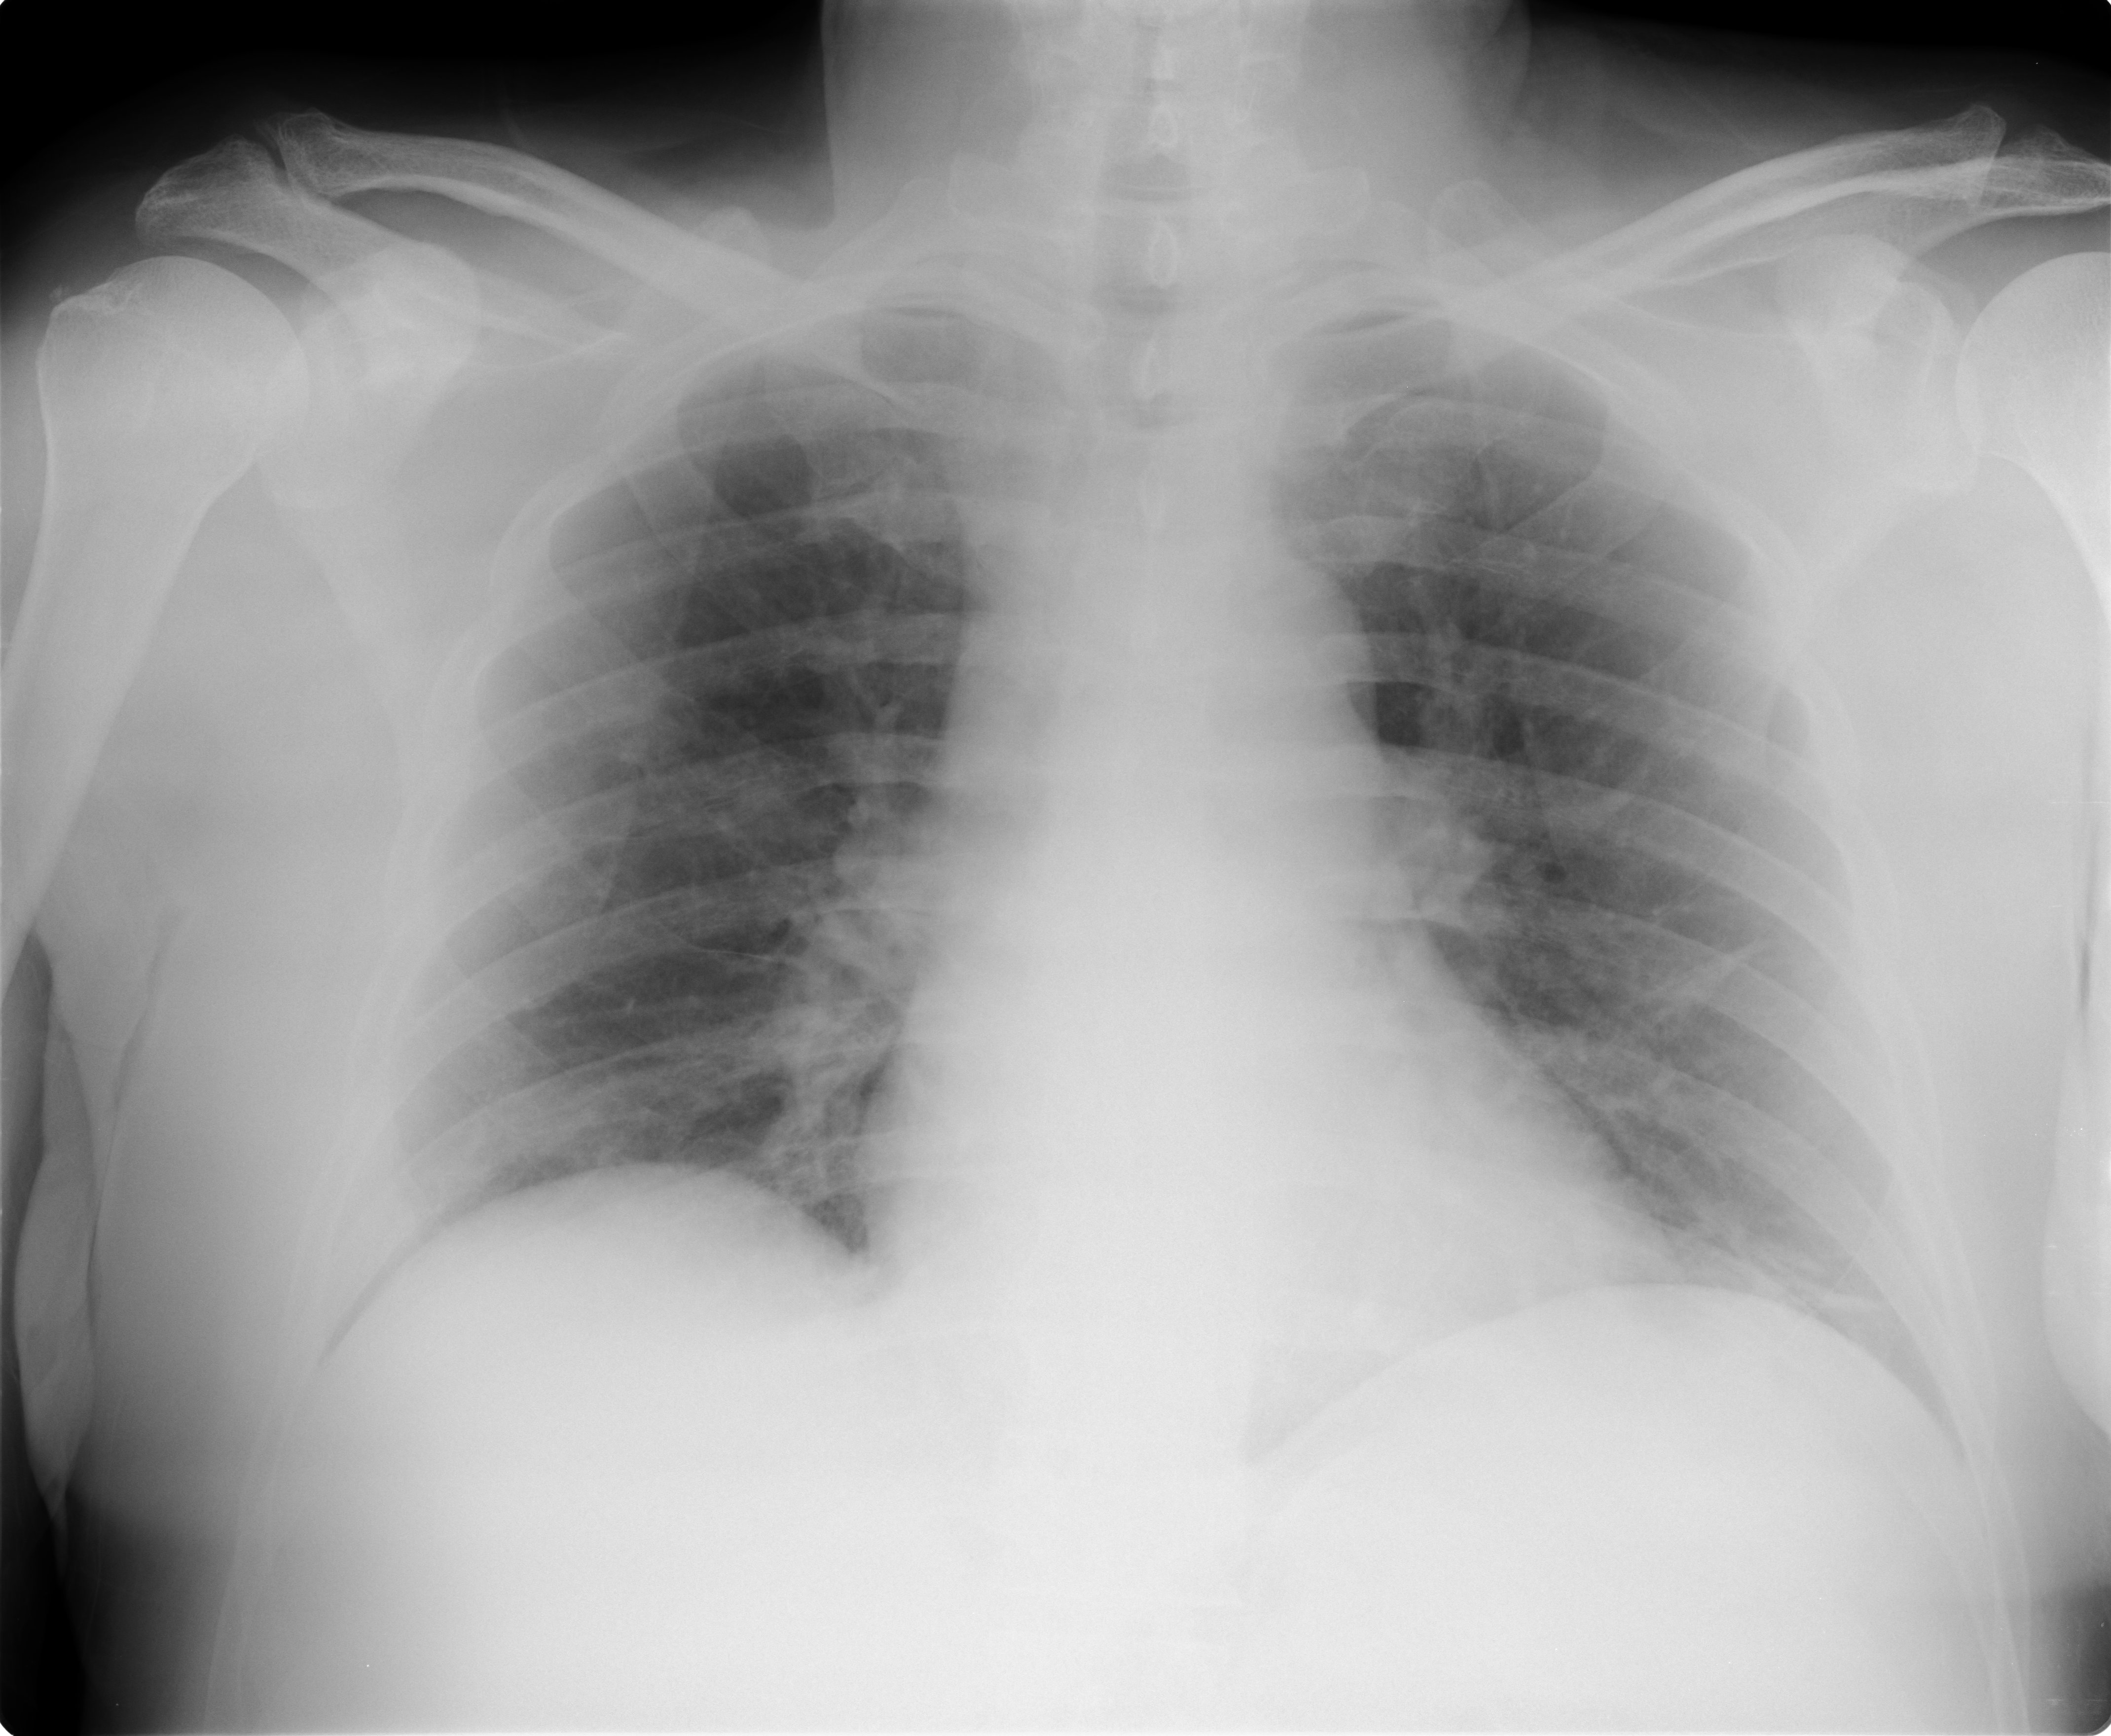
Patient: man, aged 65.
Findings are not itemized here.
Chest X-ray (CXR).
The patient's COVID-19 swab test came back positive.
Review by radiologists found no apparent lung pathology.